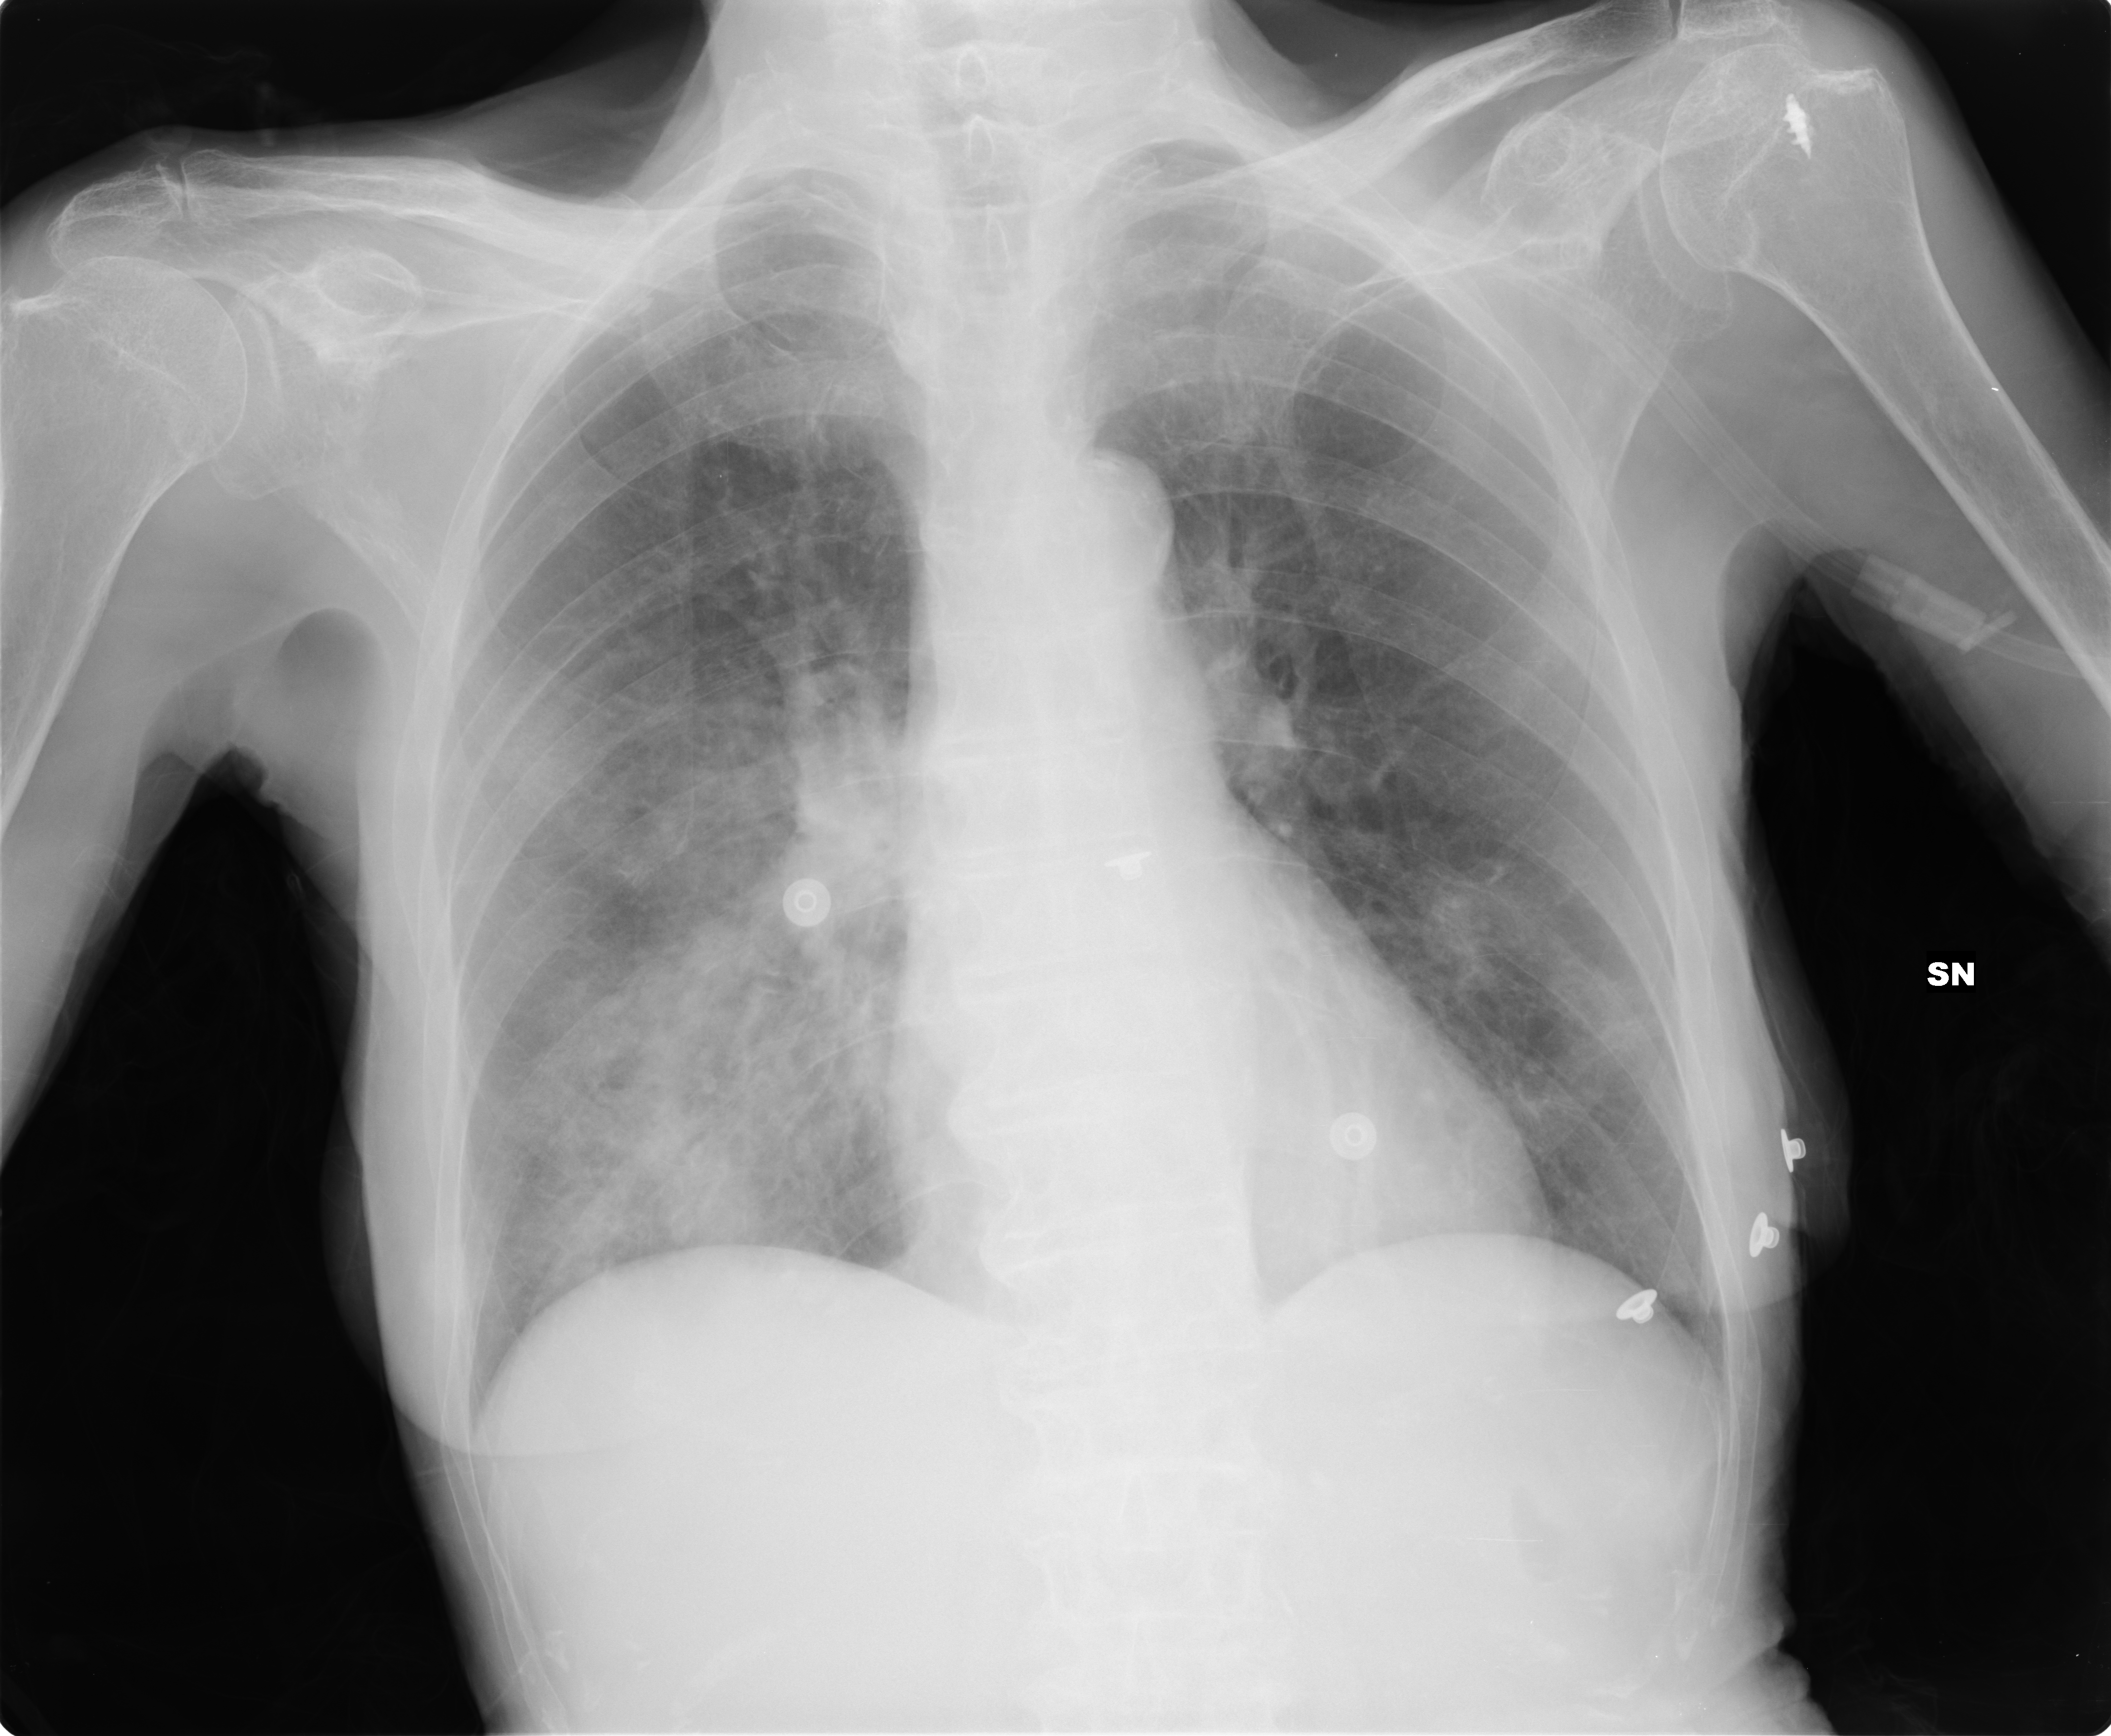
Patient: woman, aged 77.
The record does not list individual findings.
This is a radiograph of the chest.
A nasopharyngeal swab did not detect SARS-CoV-2 in this patient.
On radiologist review, at least one radiological finding was present.